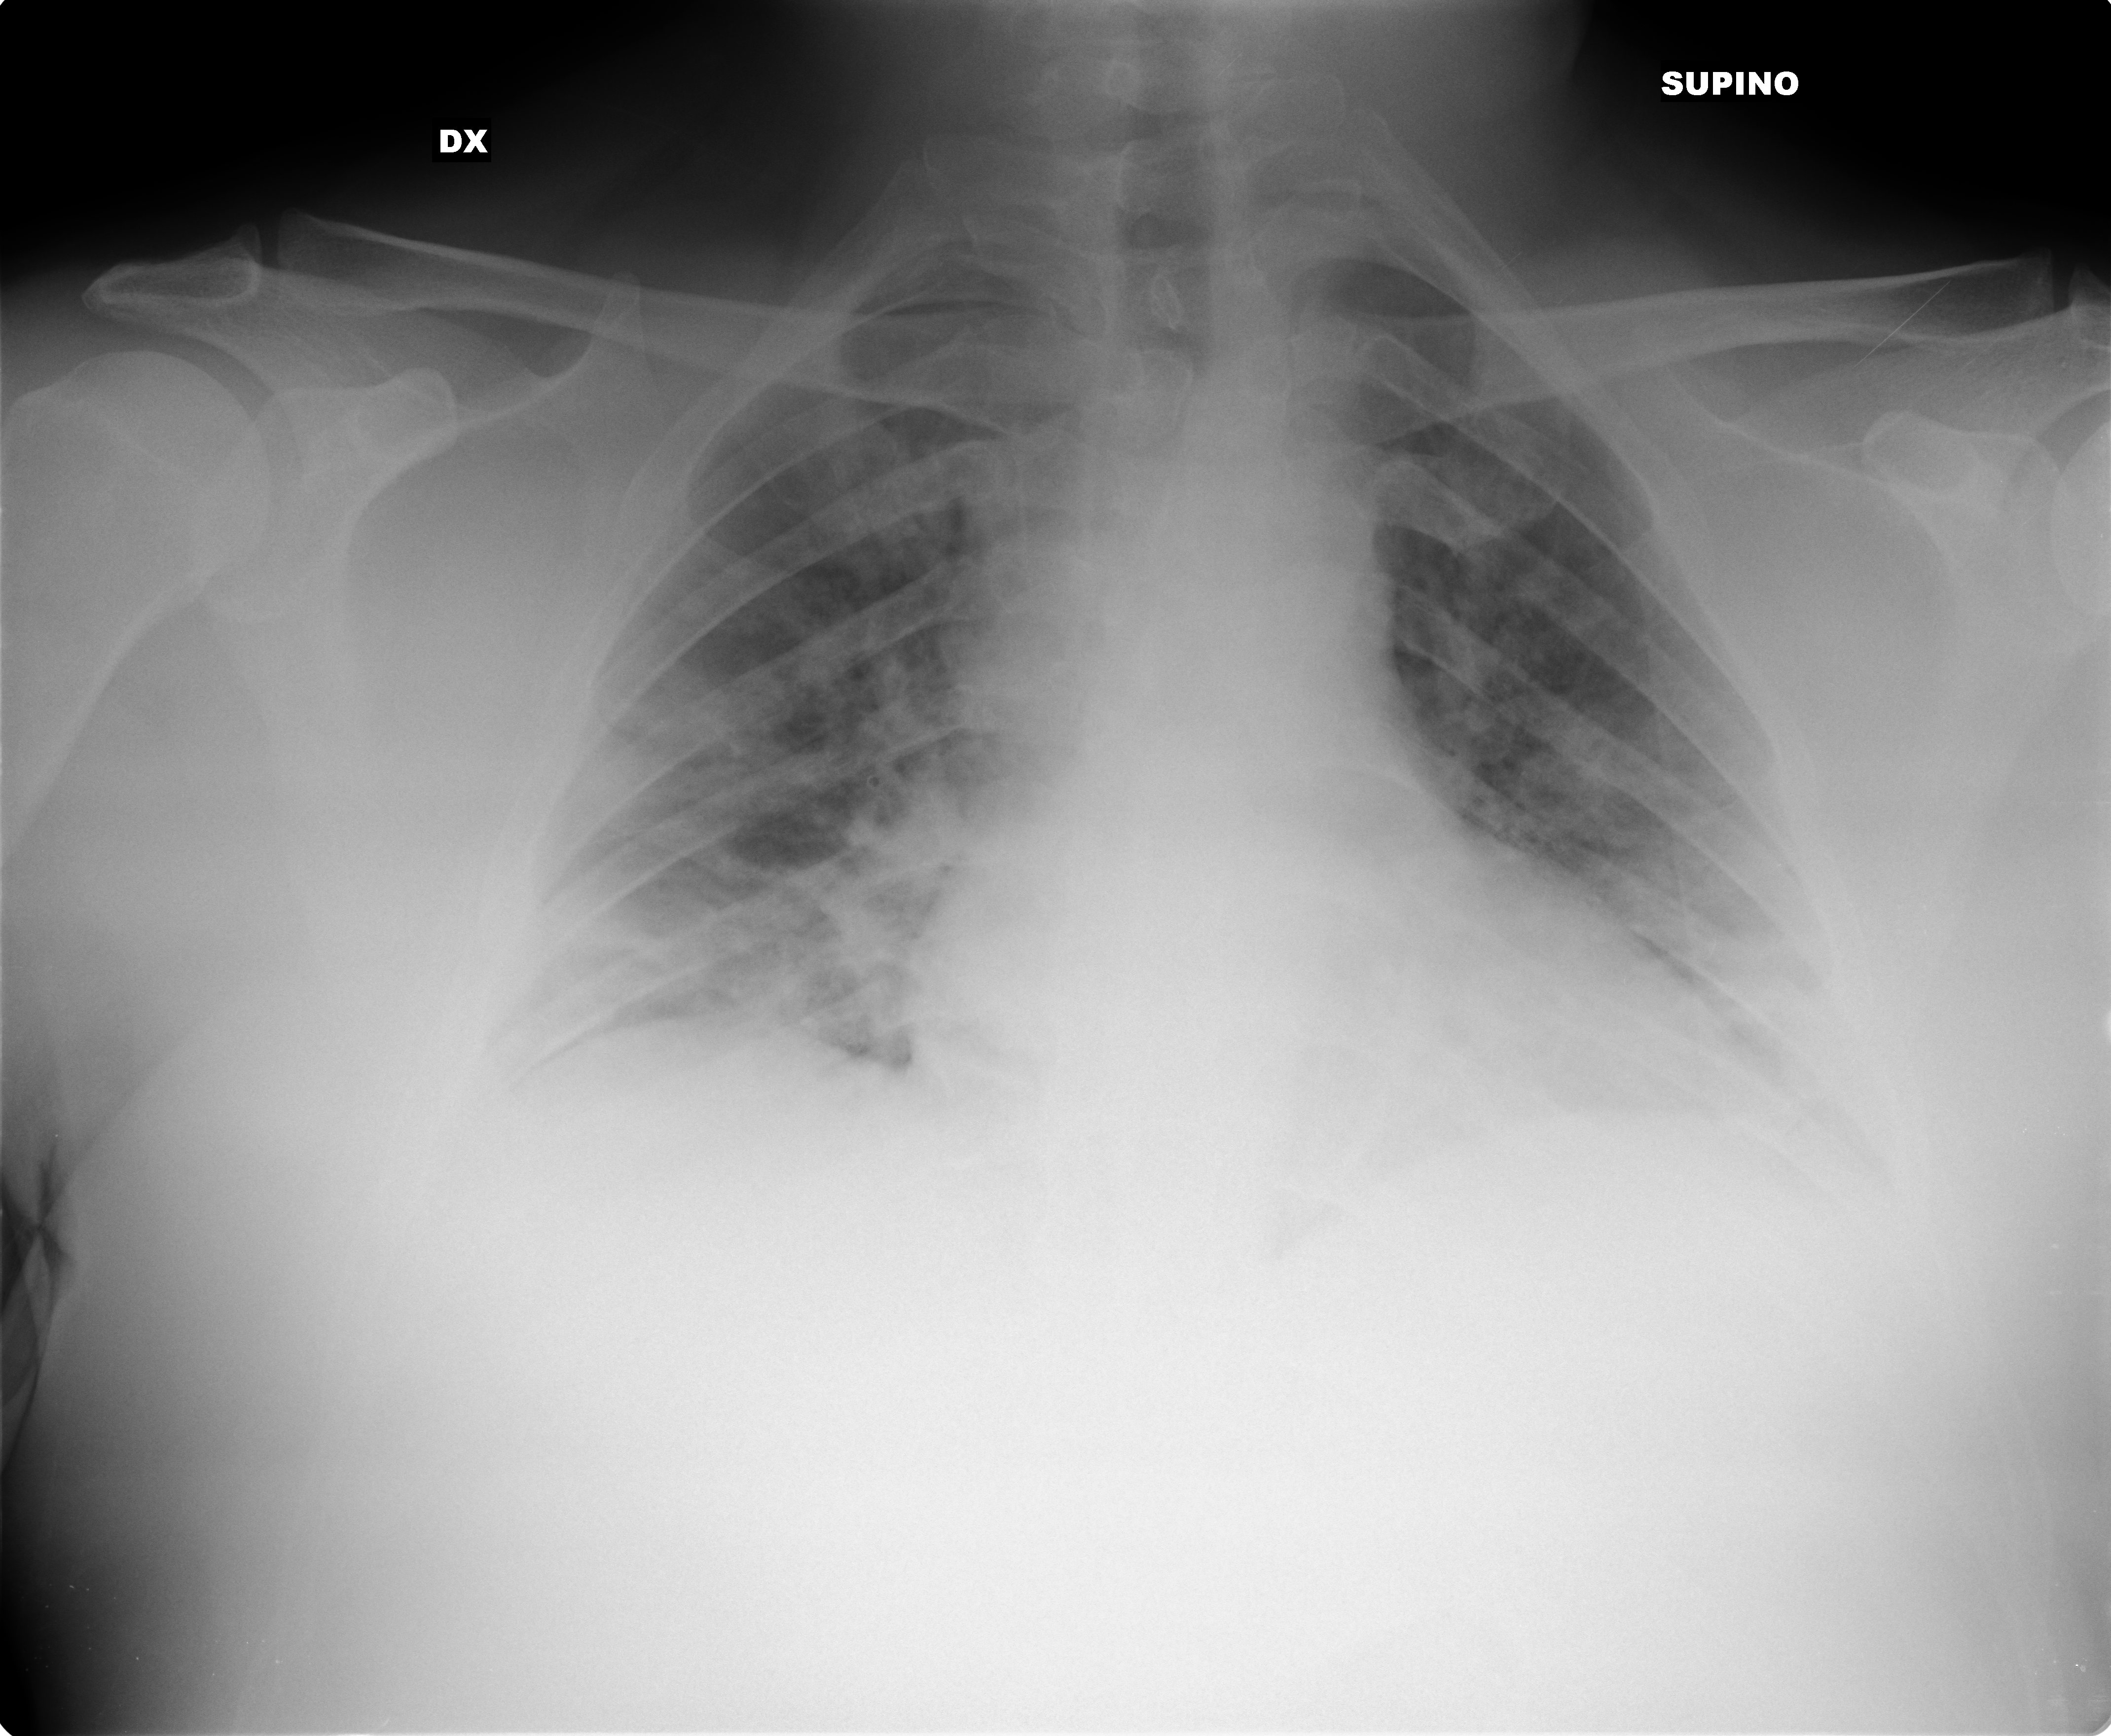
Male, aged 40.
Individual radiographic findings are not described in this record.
Radiograph of the thorax.
Radiologists recorded an abnormal finding.
A nasopharyngeal swab confirmed SARS-CoV-2 infection in this patient.